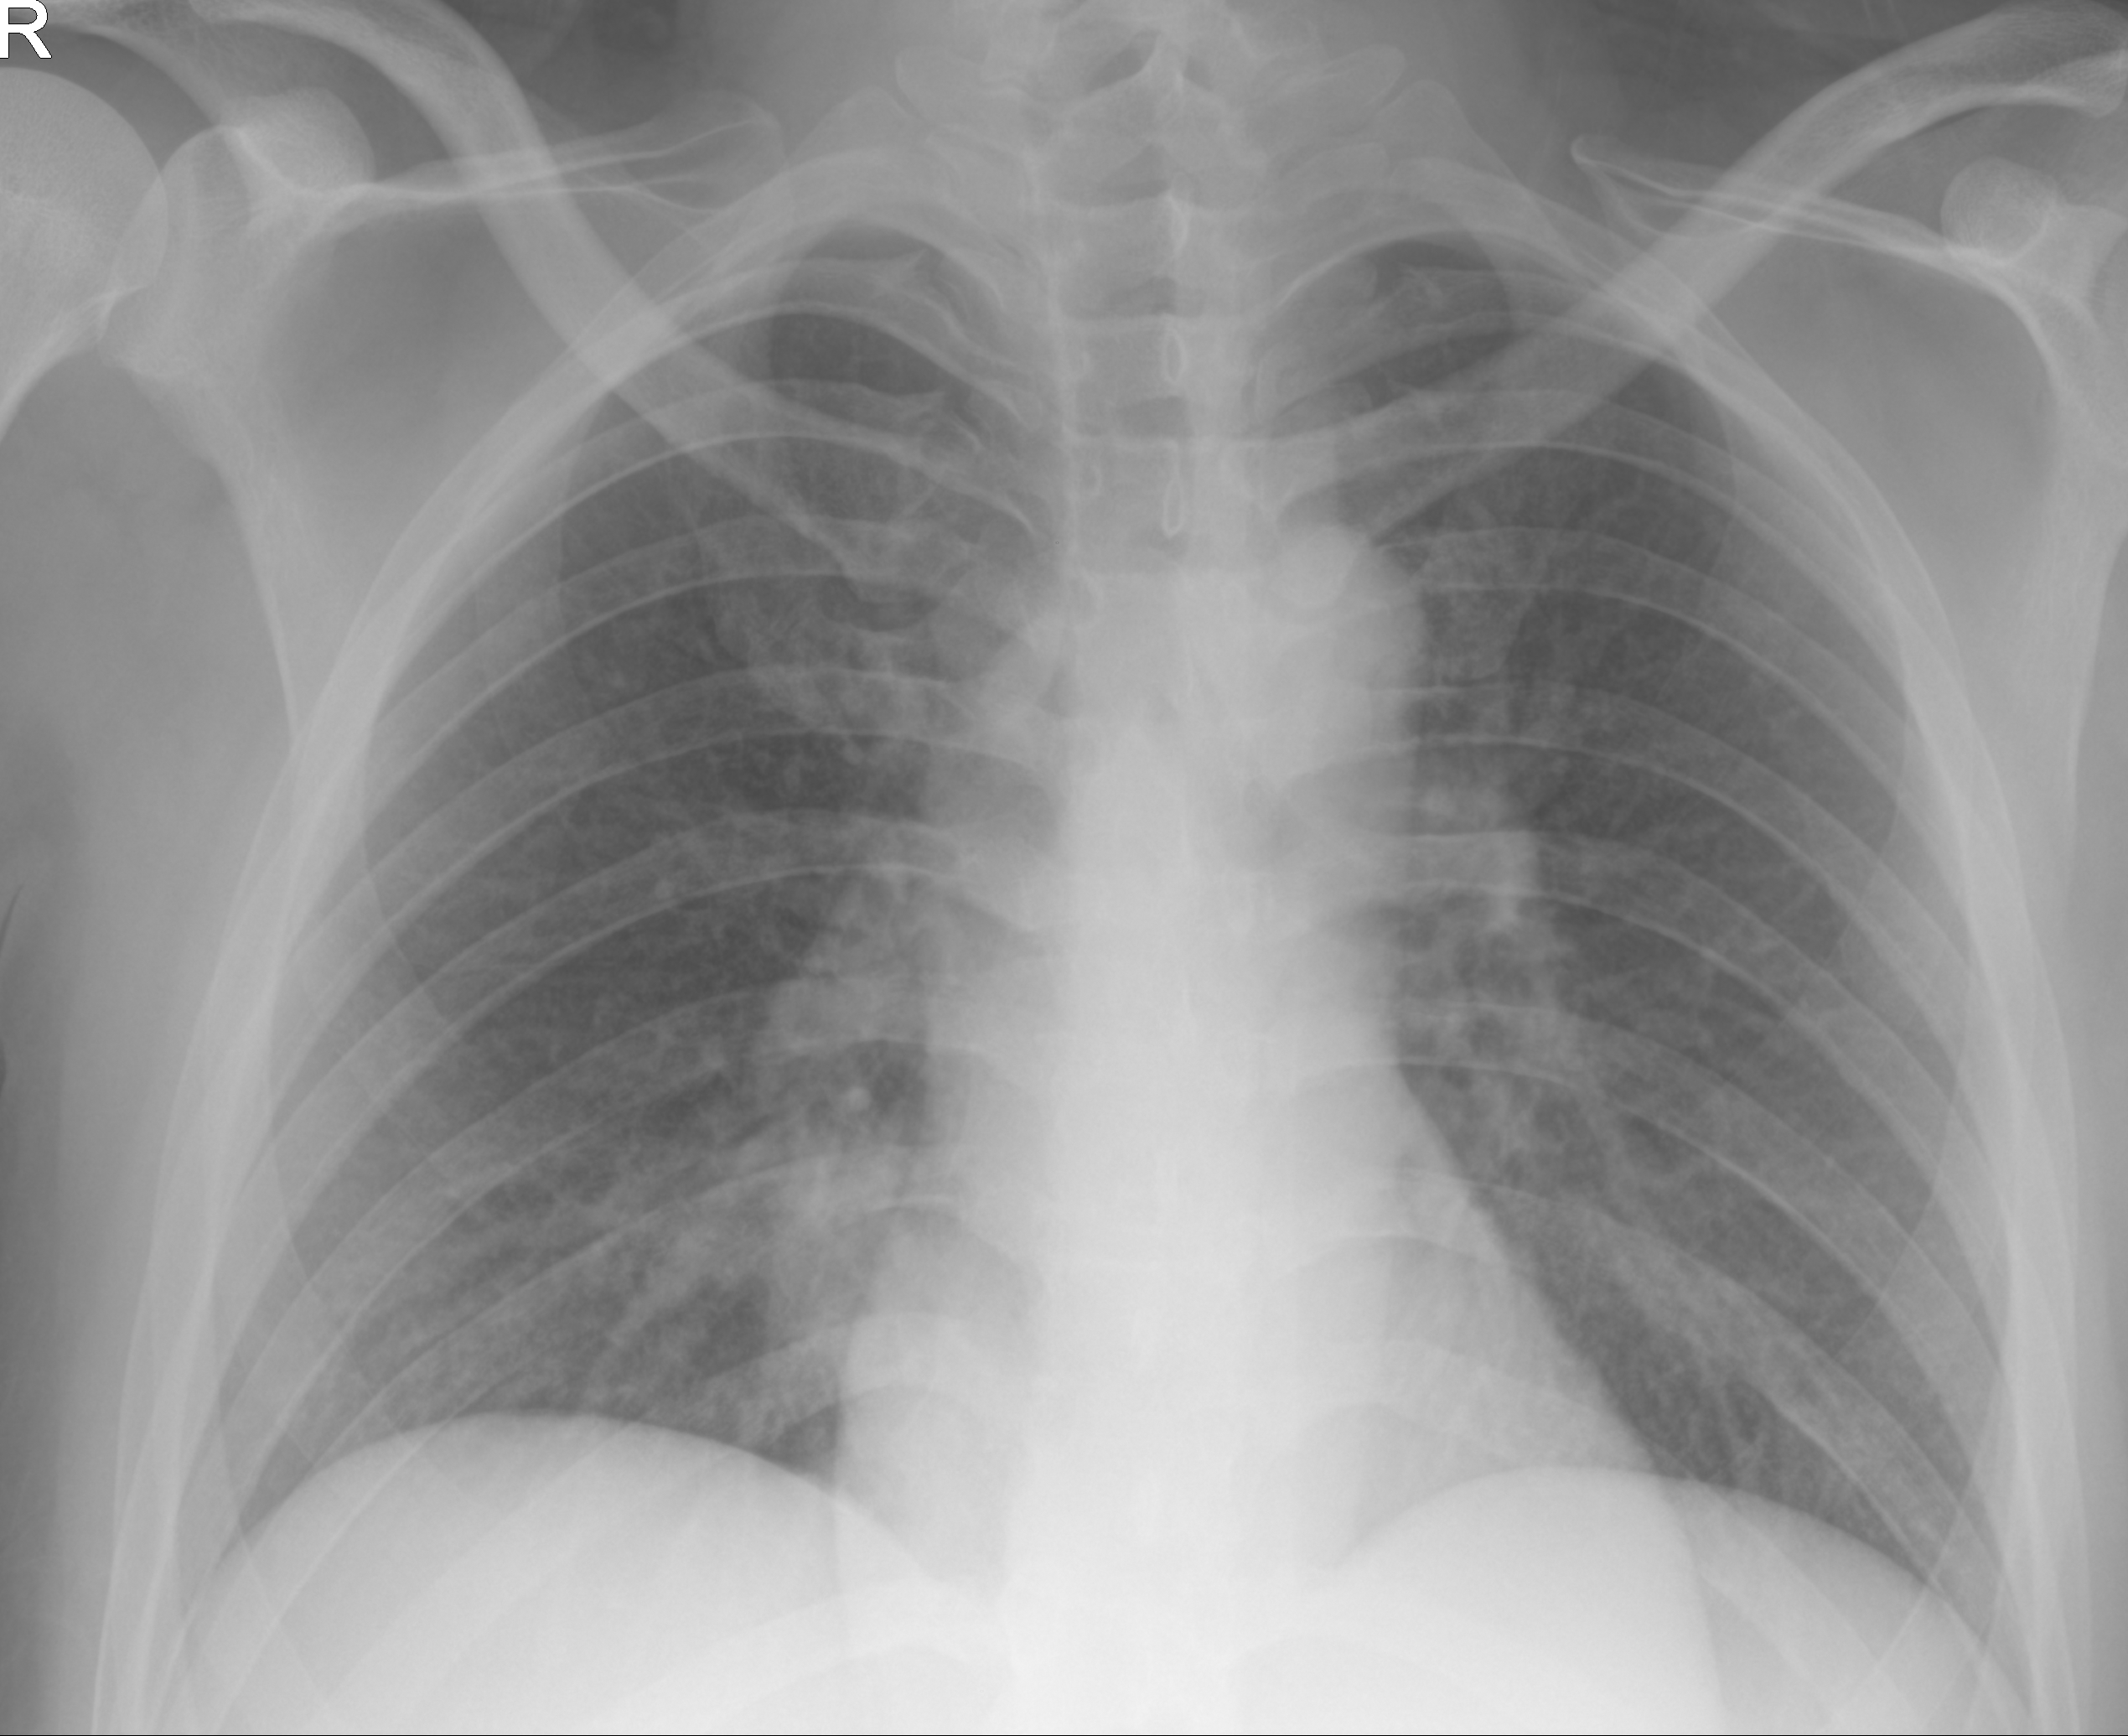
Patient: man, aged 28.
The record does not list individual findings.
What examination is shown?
Chest X-ray (CXR).
The patient tested negative for COVID-19 on a nasopharyngeal swab.